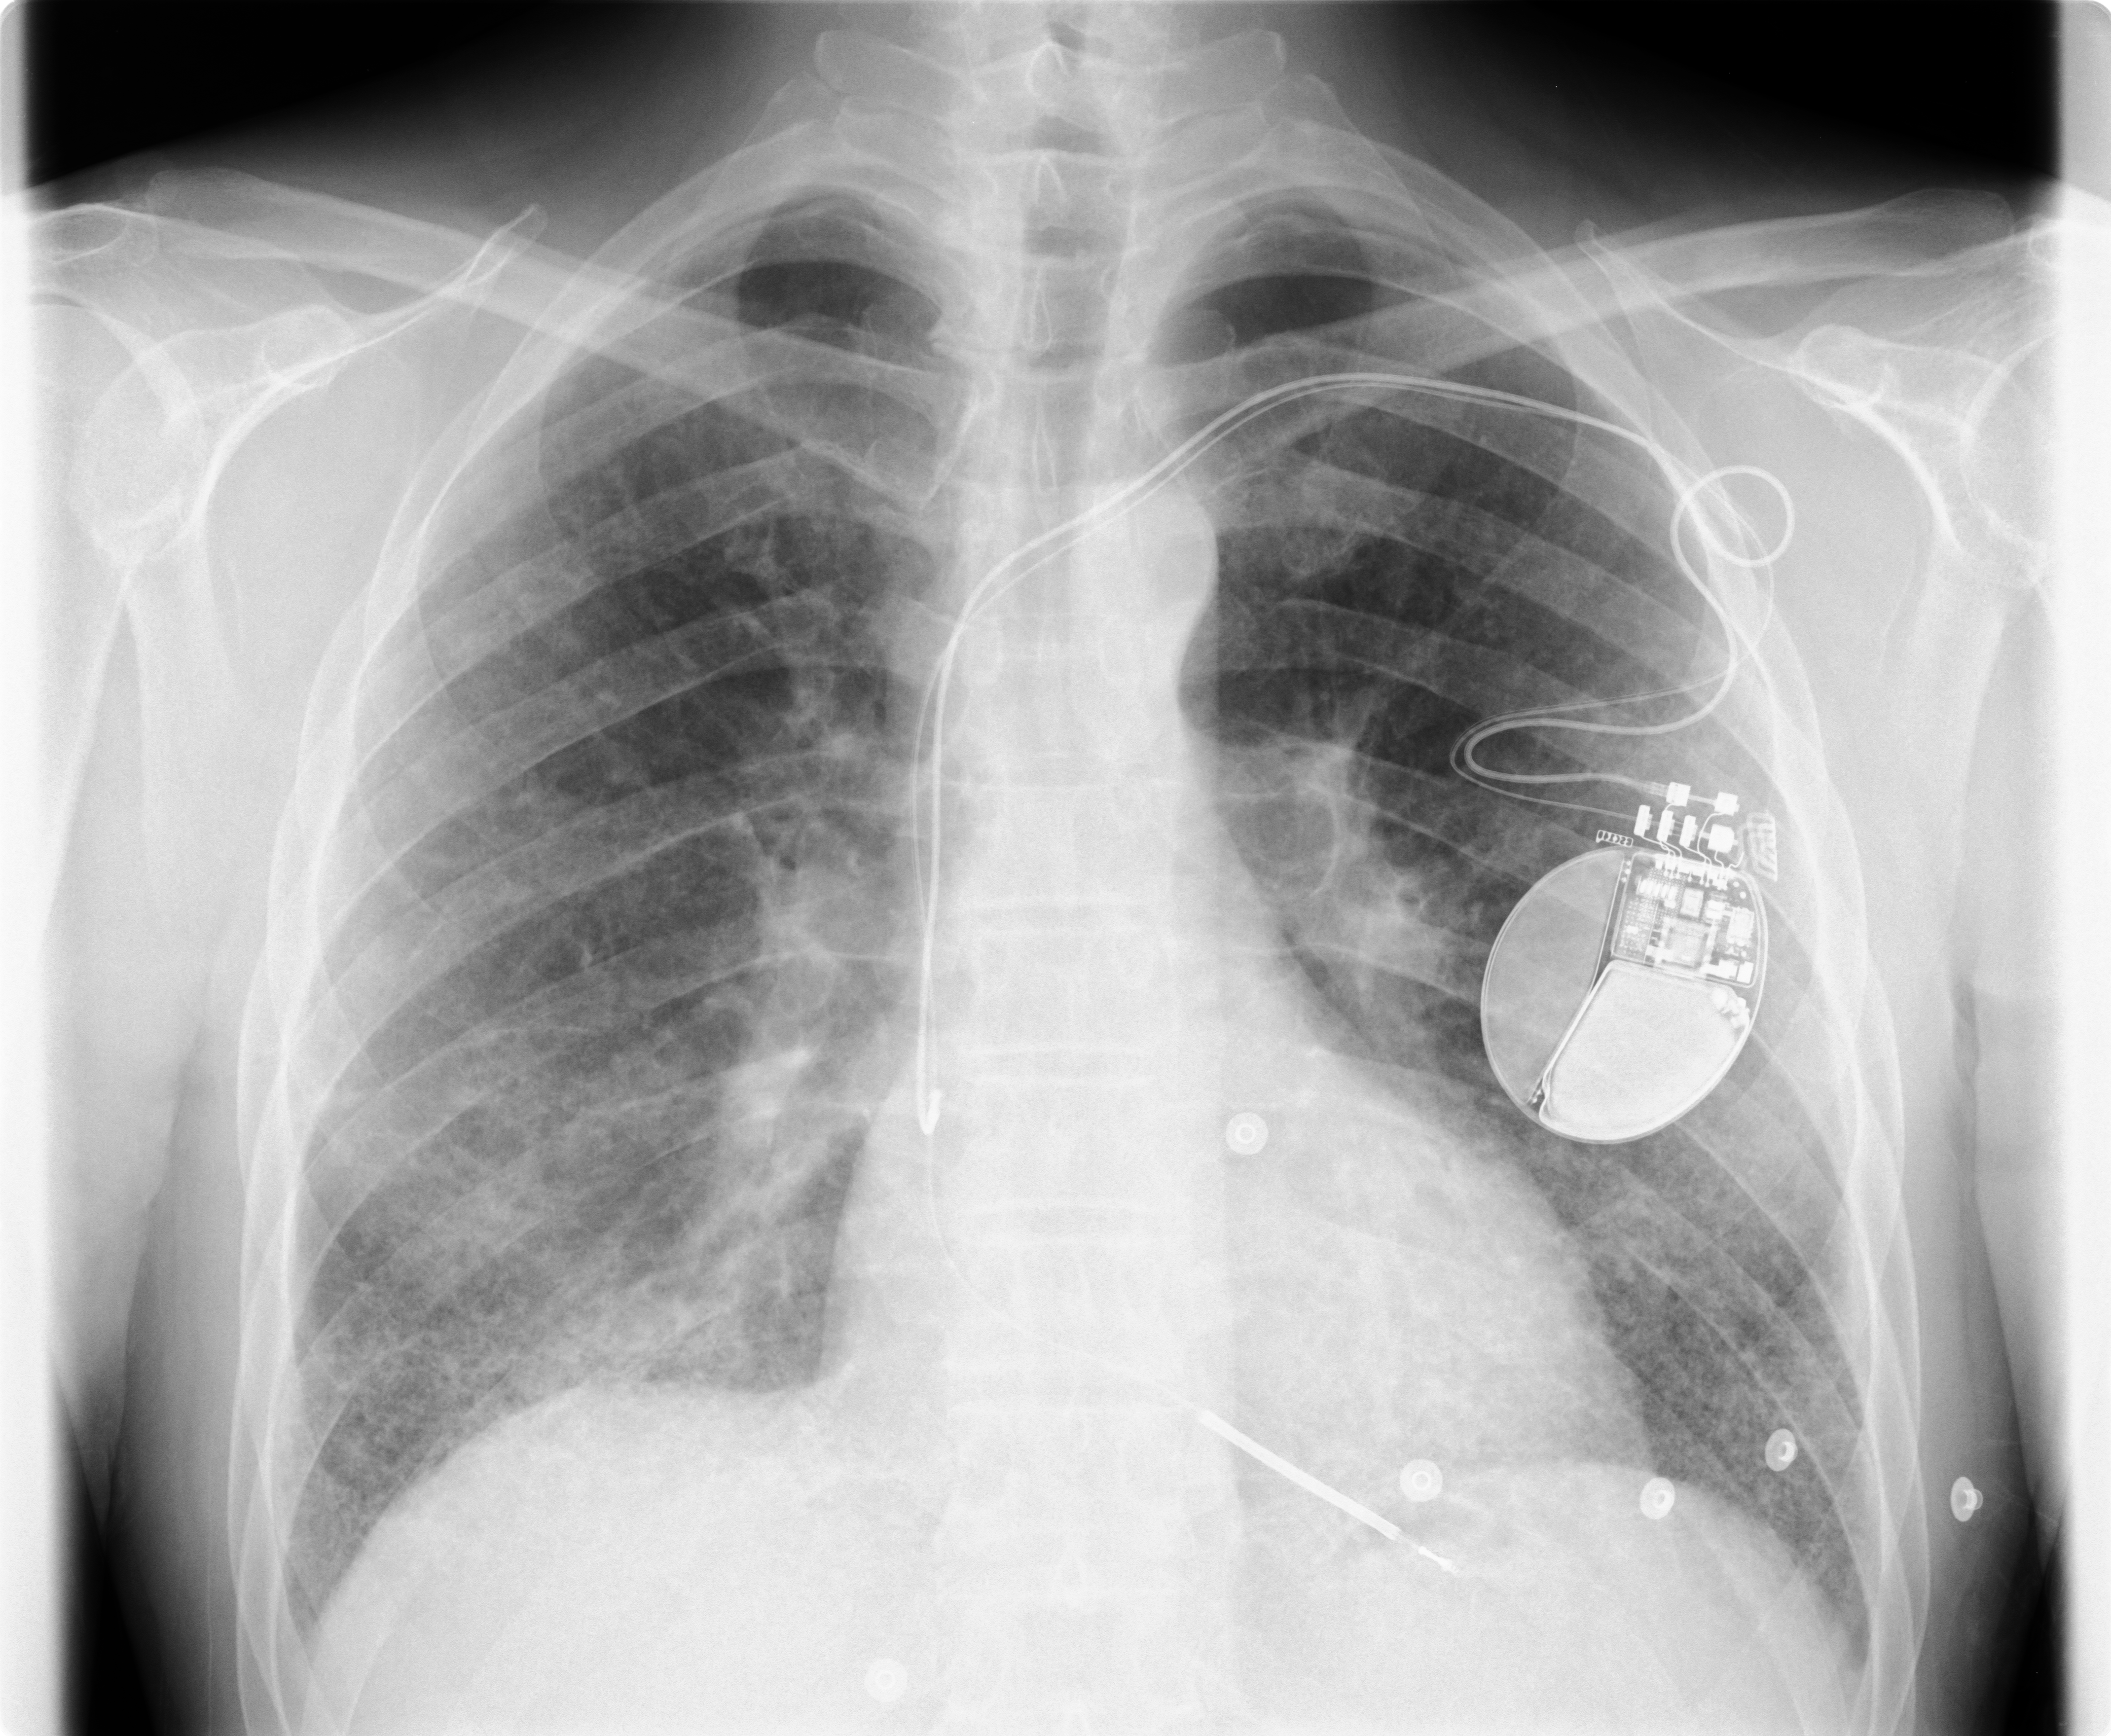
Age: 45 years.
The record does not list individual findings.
Study: chest radiograph
Patient sex: male
SARS-CoV-2 swab result: negative
Radiologists' label: no apparent lung abnormality